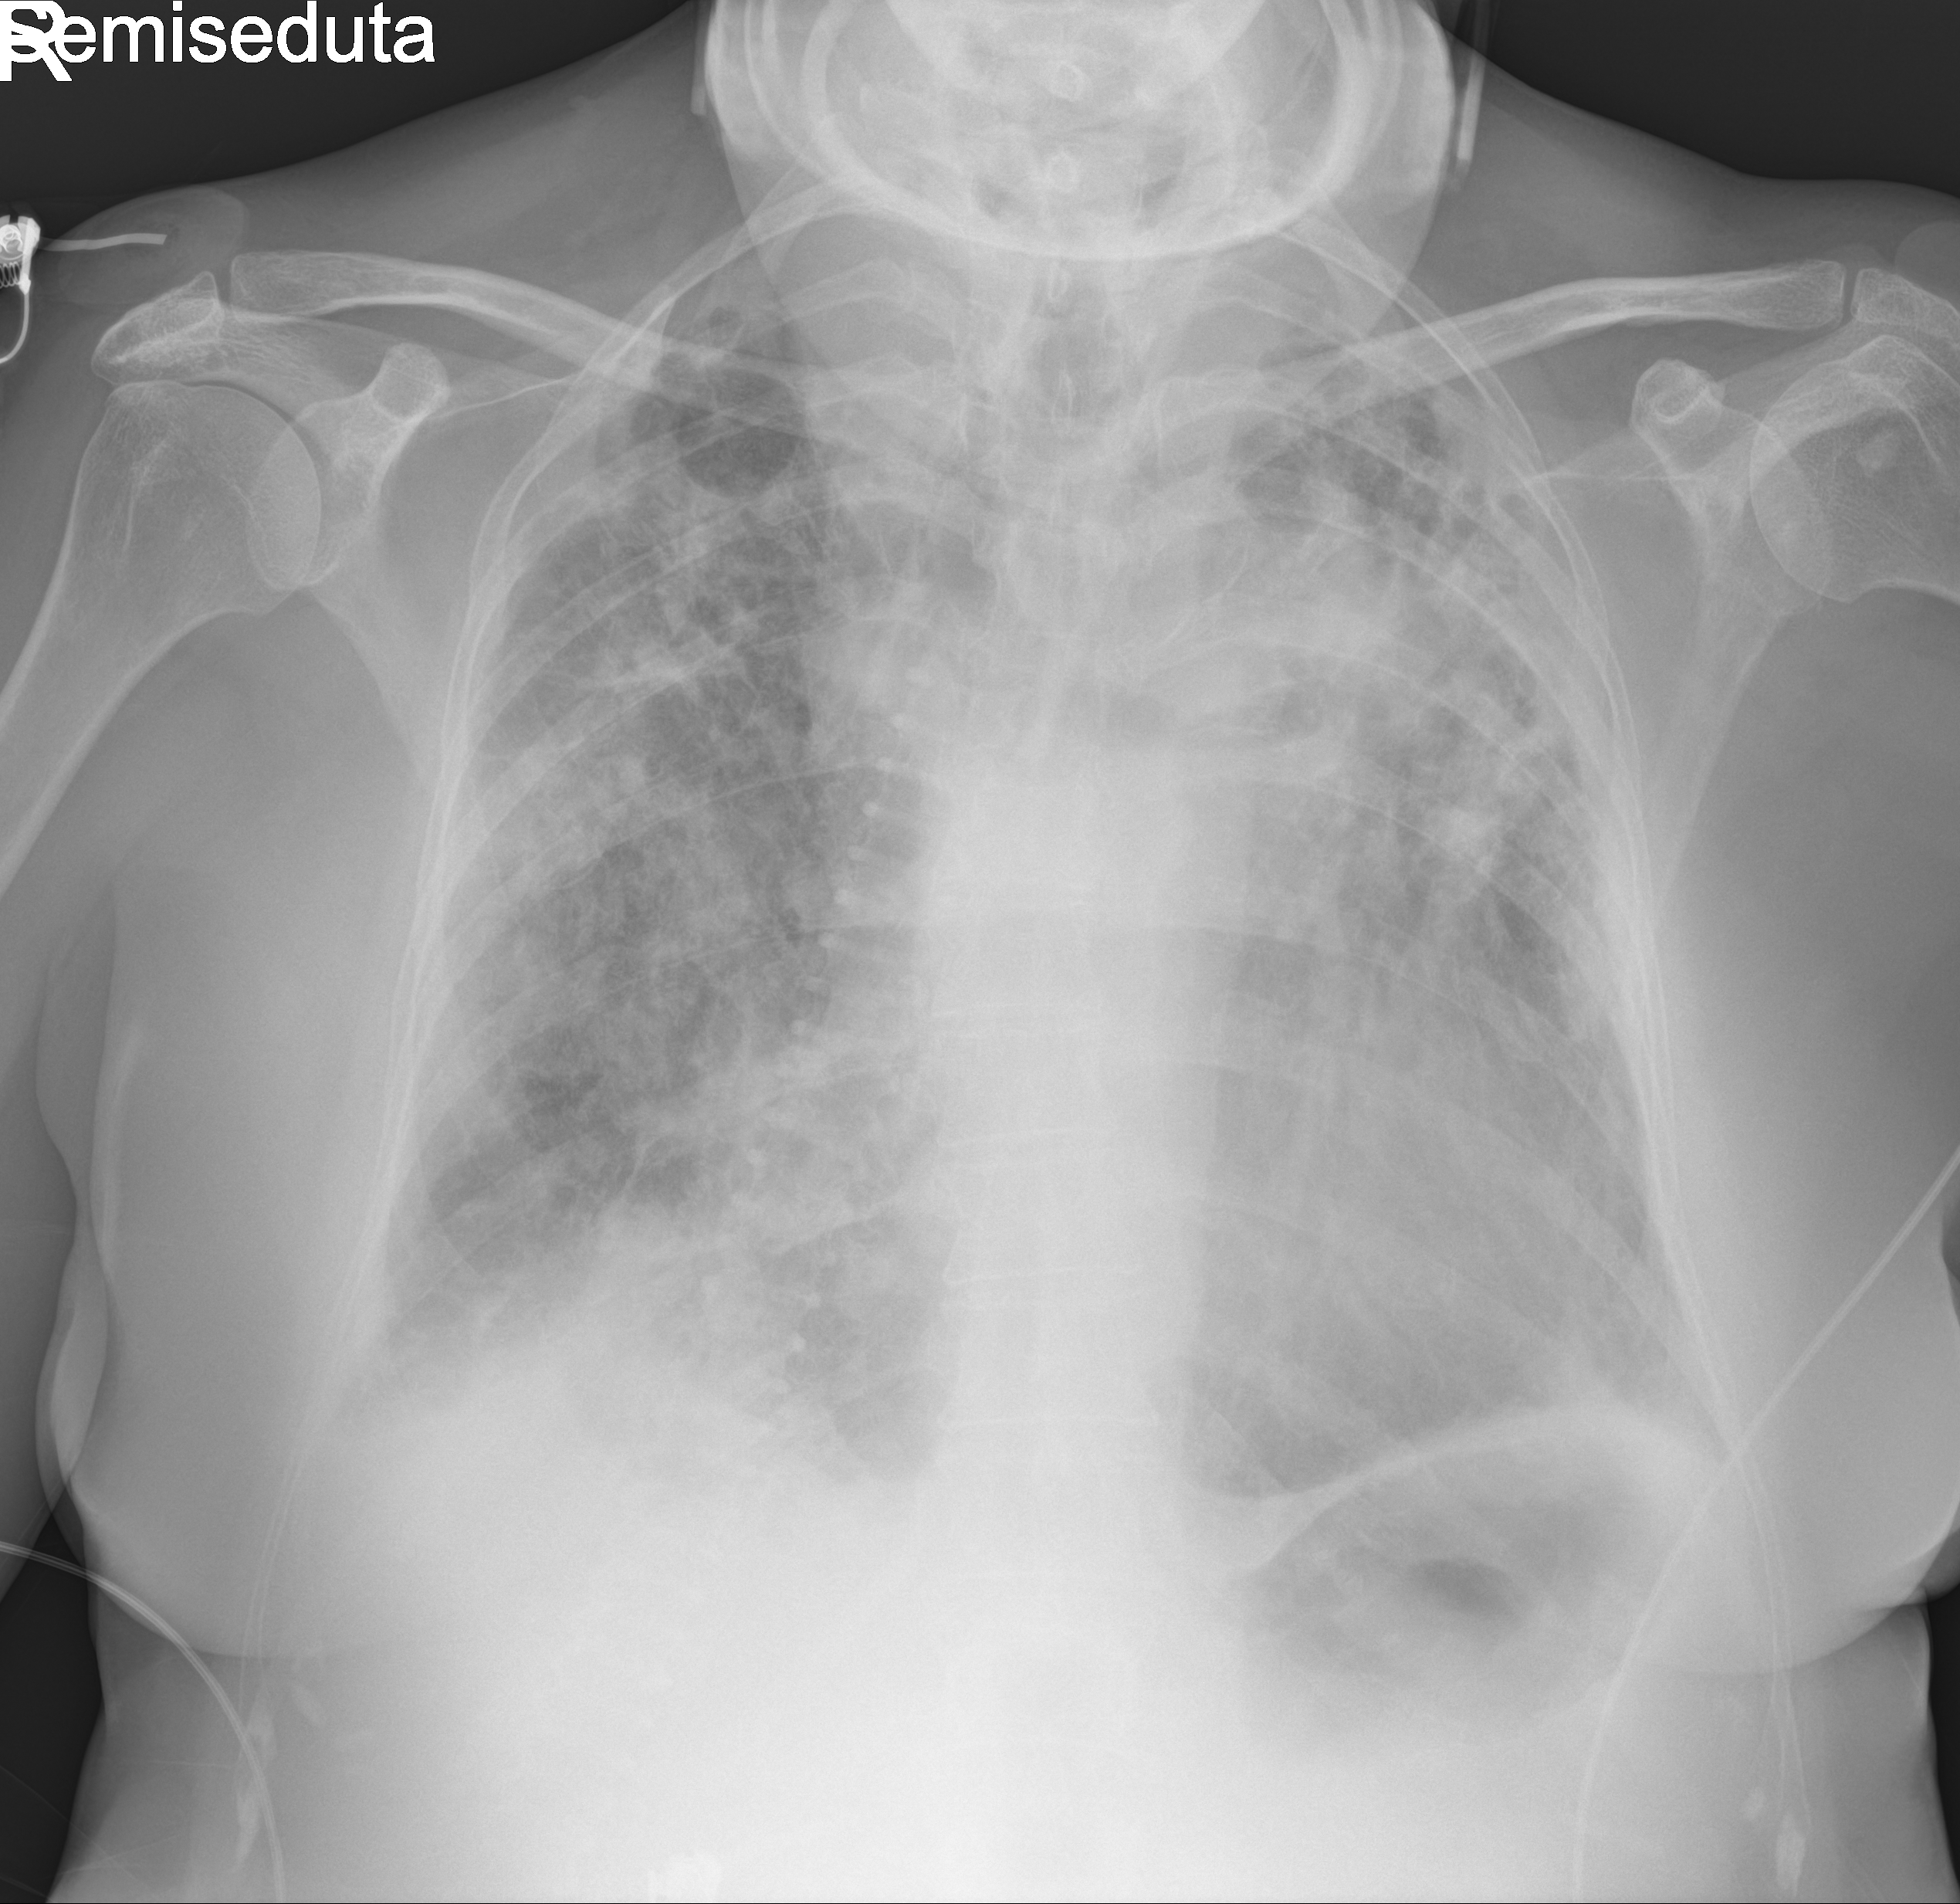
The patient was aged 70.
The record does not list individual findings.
Examination: CXR
Projection: anteroposterior (AP)
Sex: female
COVID-19 swab: positive